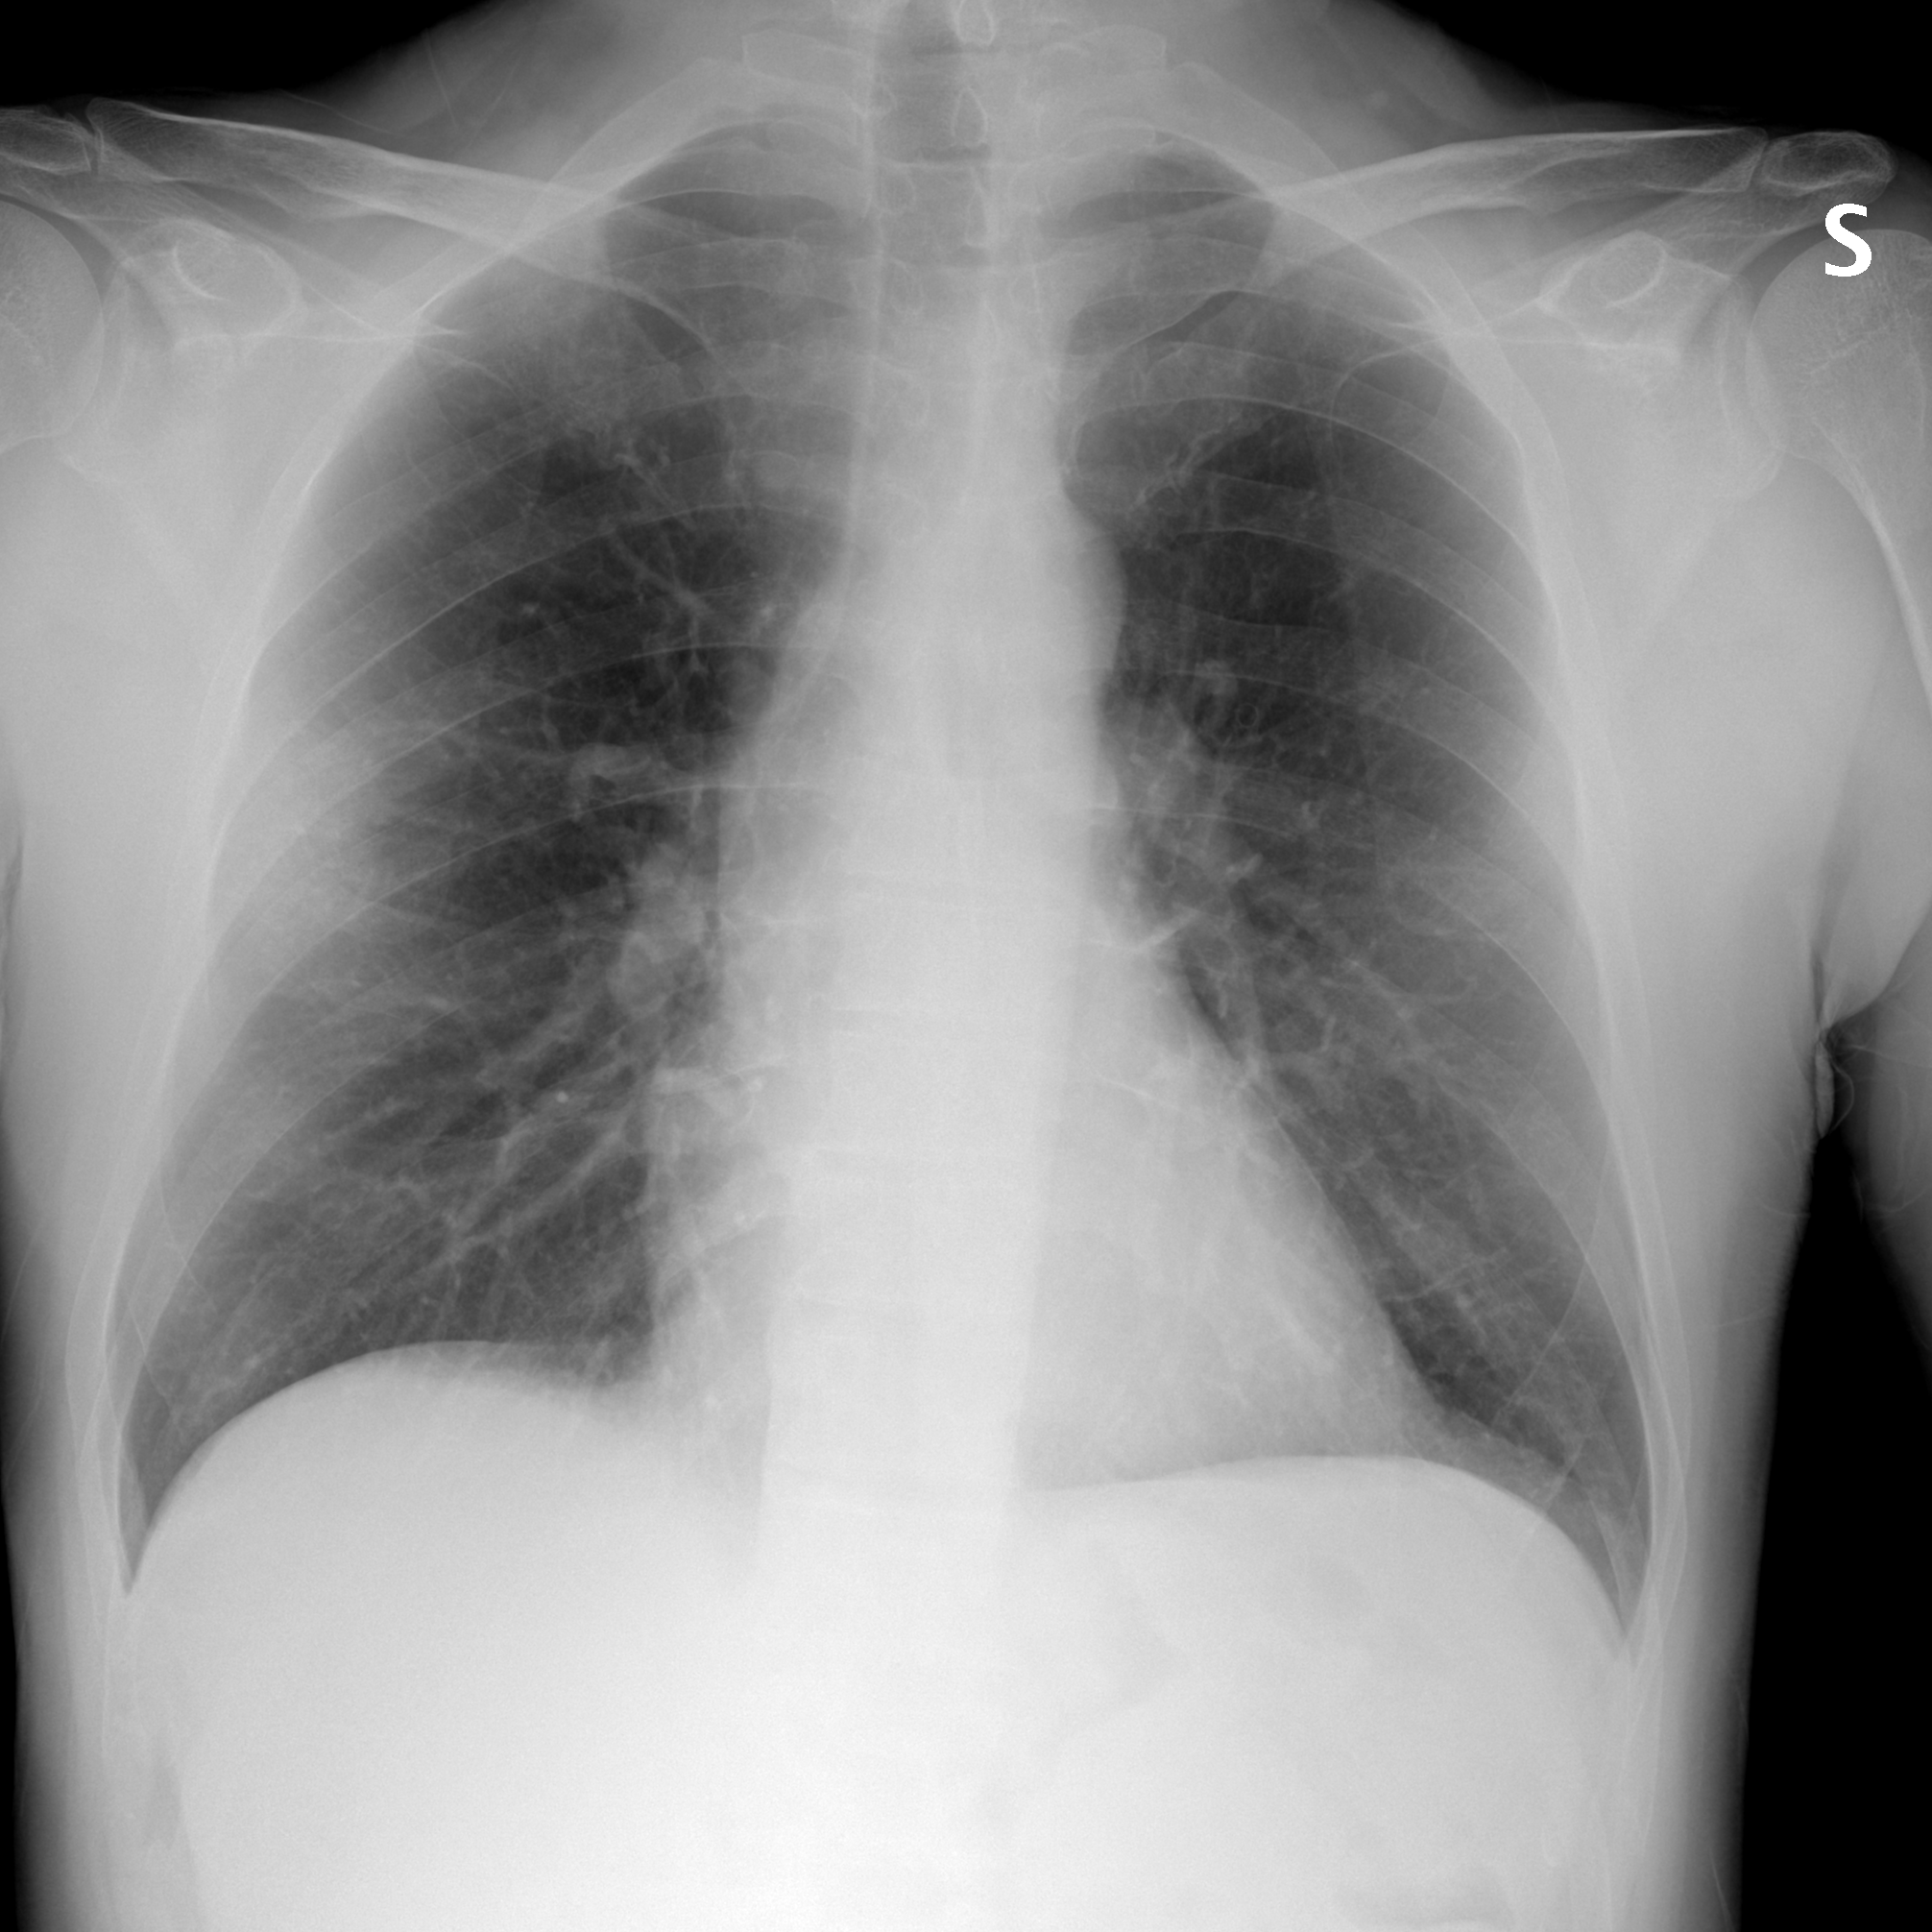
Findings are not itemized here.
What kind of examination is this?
Examination: chest radiograph.
A nasopharyngeal swab confirmed SARS-CoV-2 infection in this patient.